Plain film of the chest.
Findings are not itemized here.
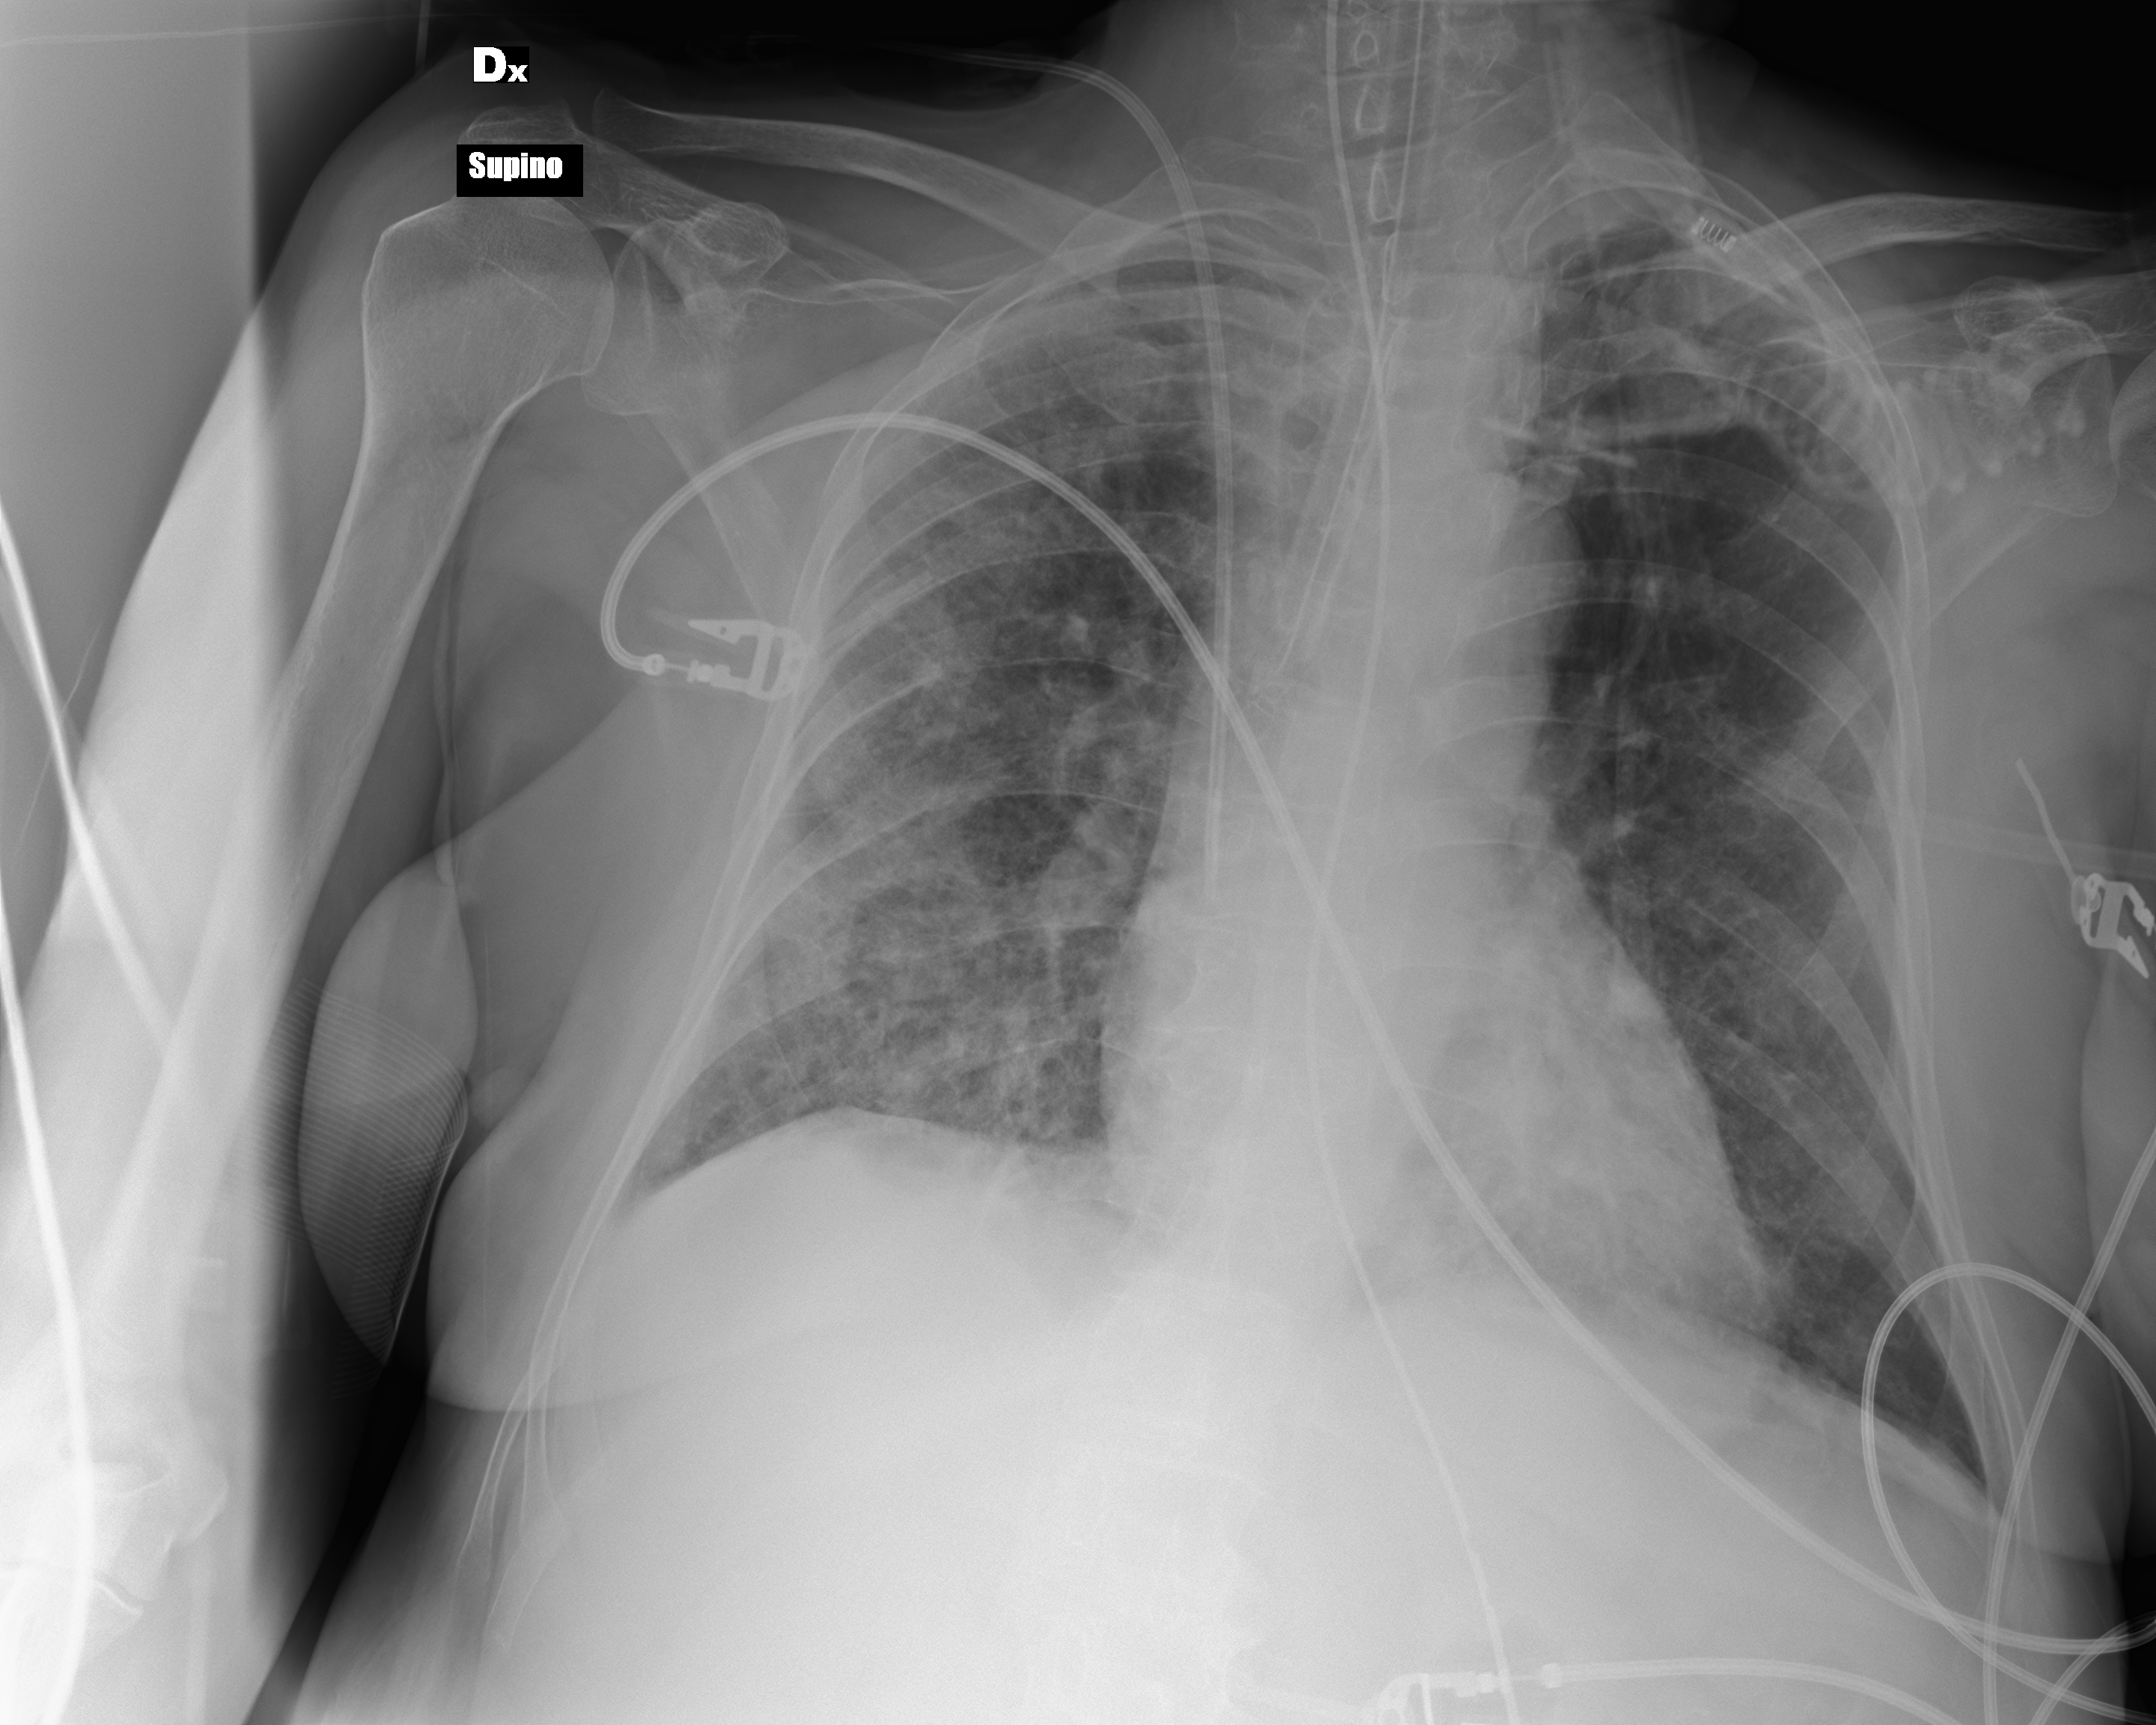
COVID-19 swab: positive